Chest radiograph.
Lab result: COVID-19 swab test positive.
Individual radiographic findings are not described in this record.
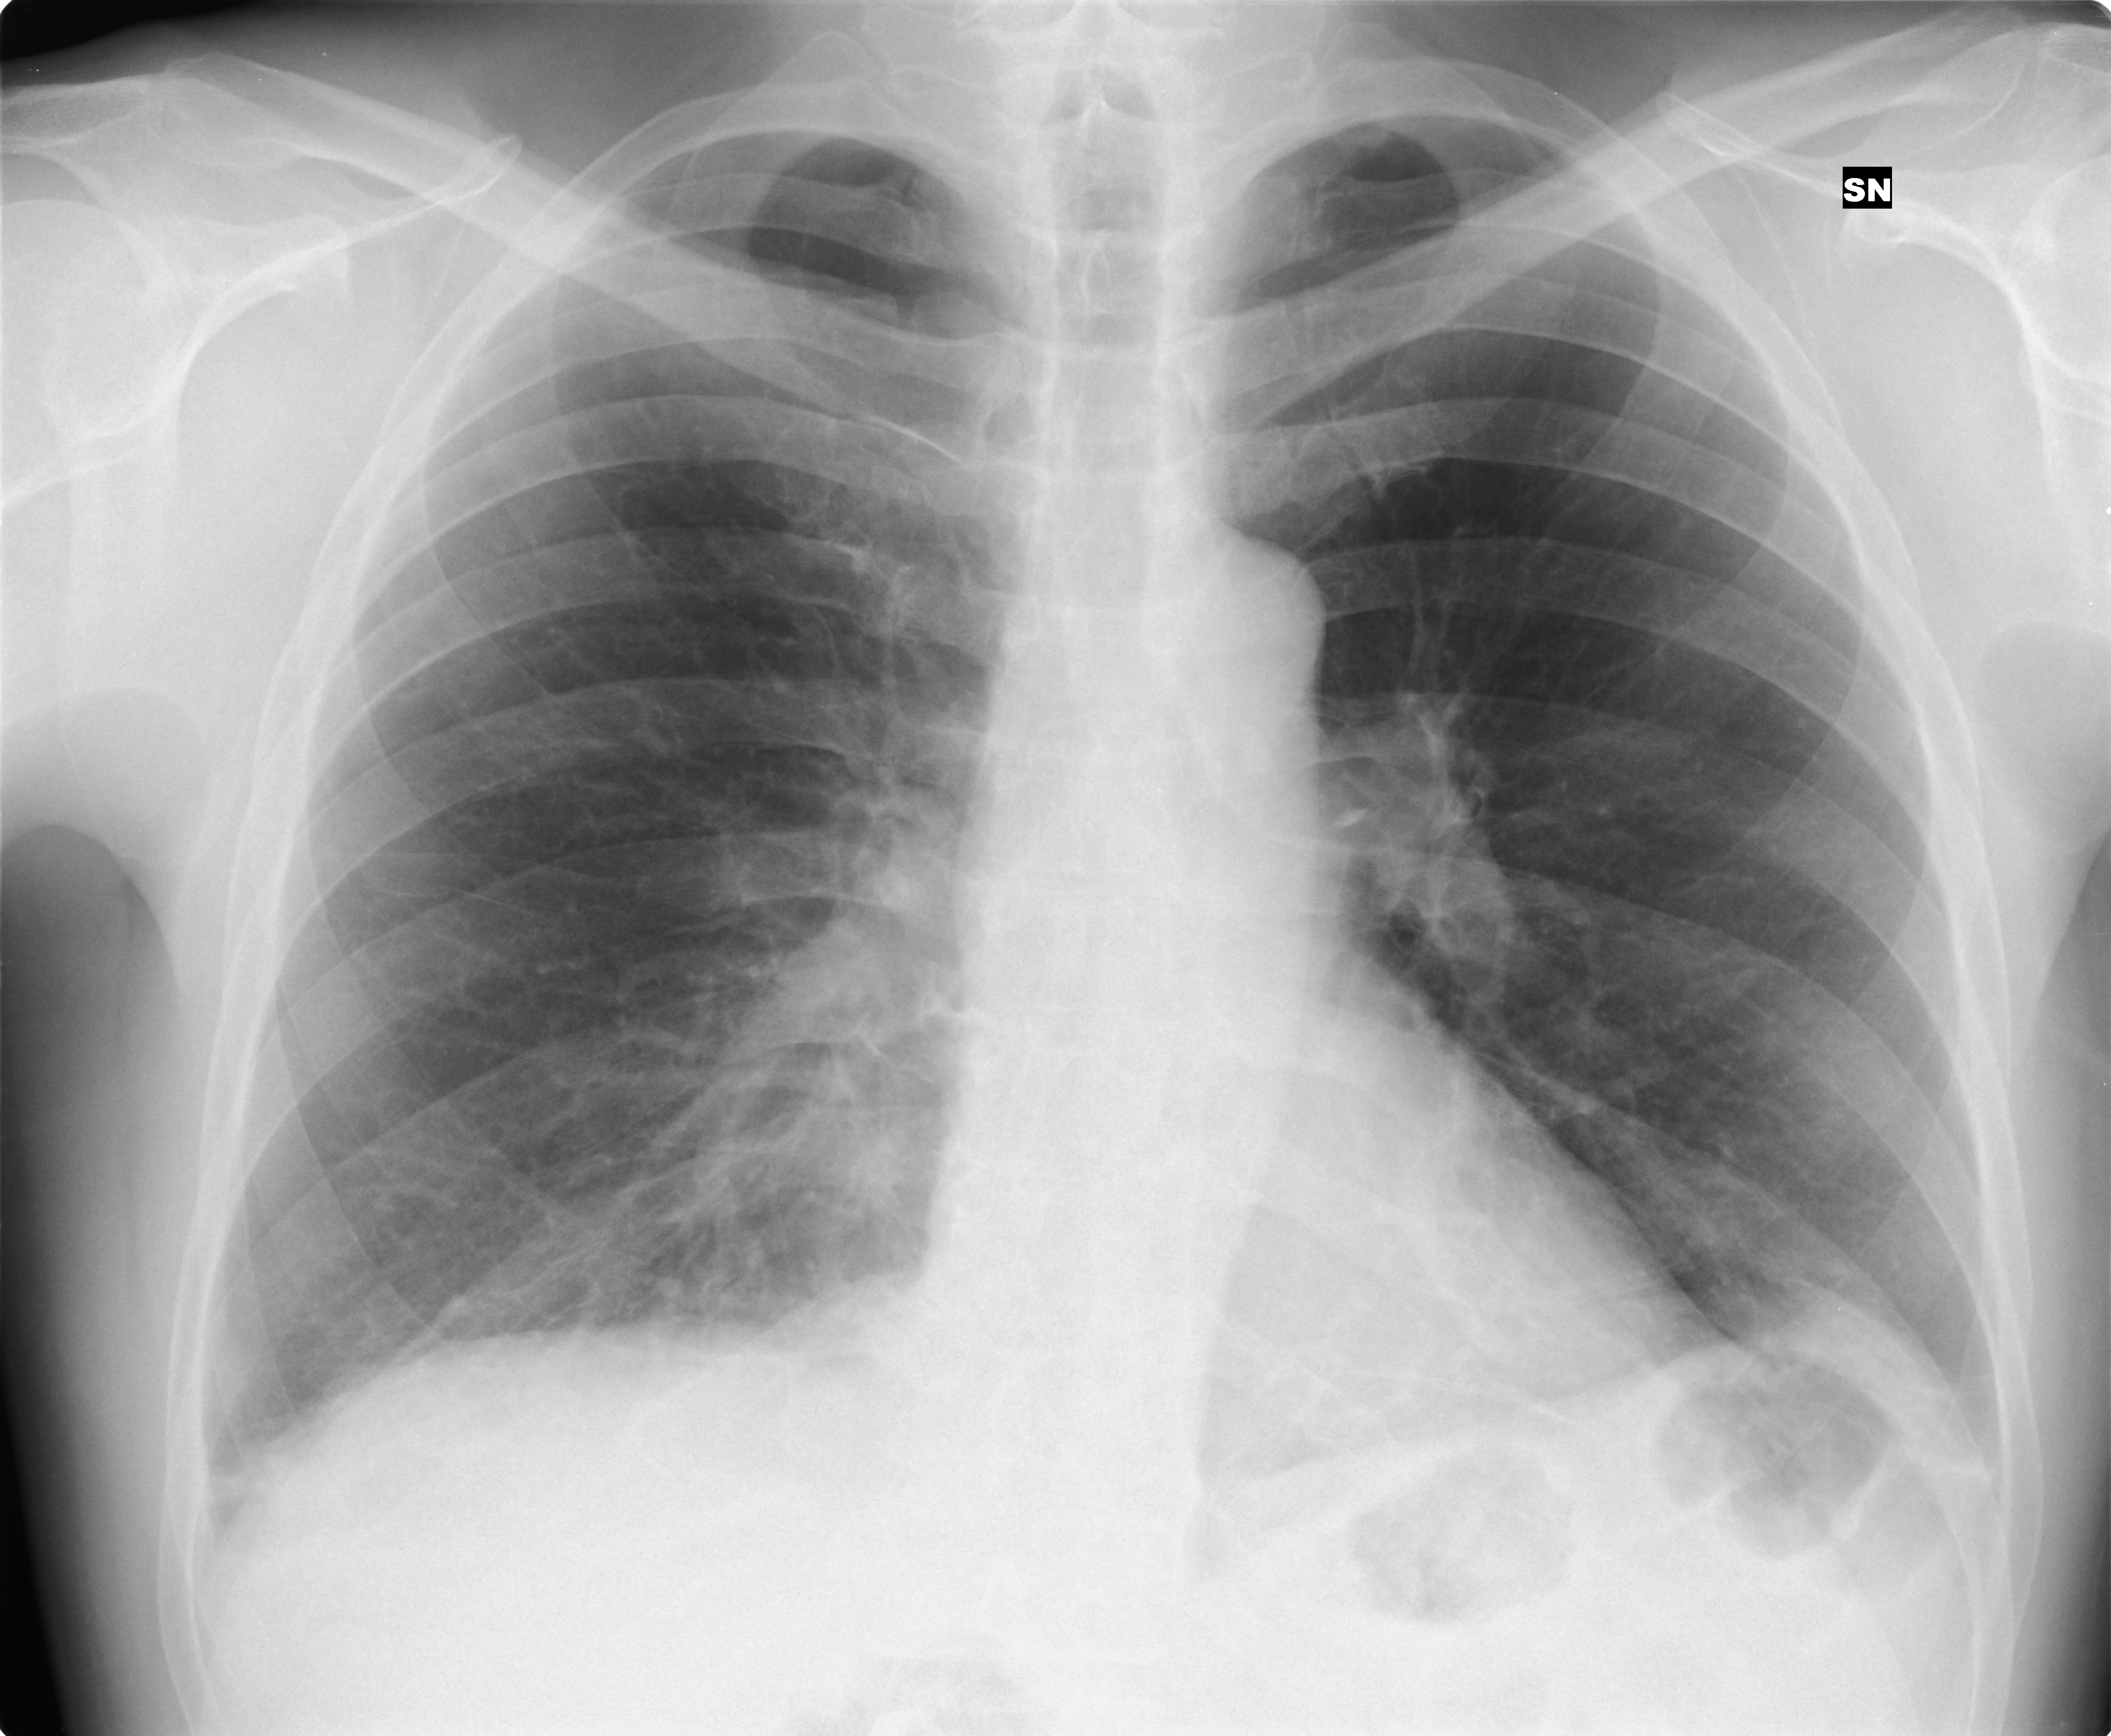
Radiologist review: abnormal finding present